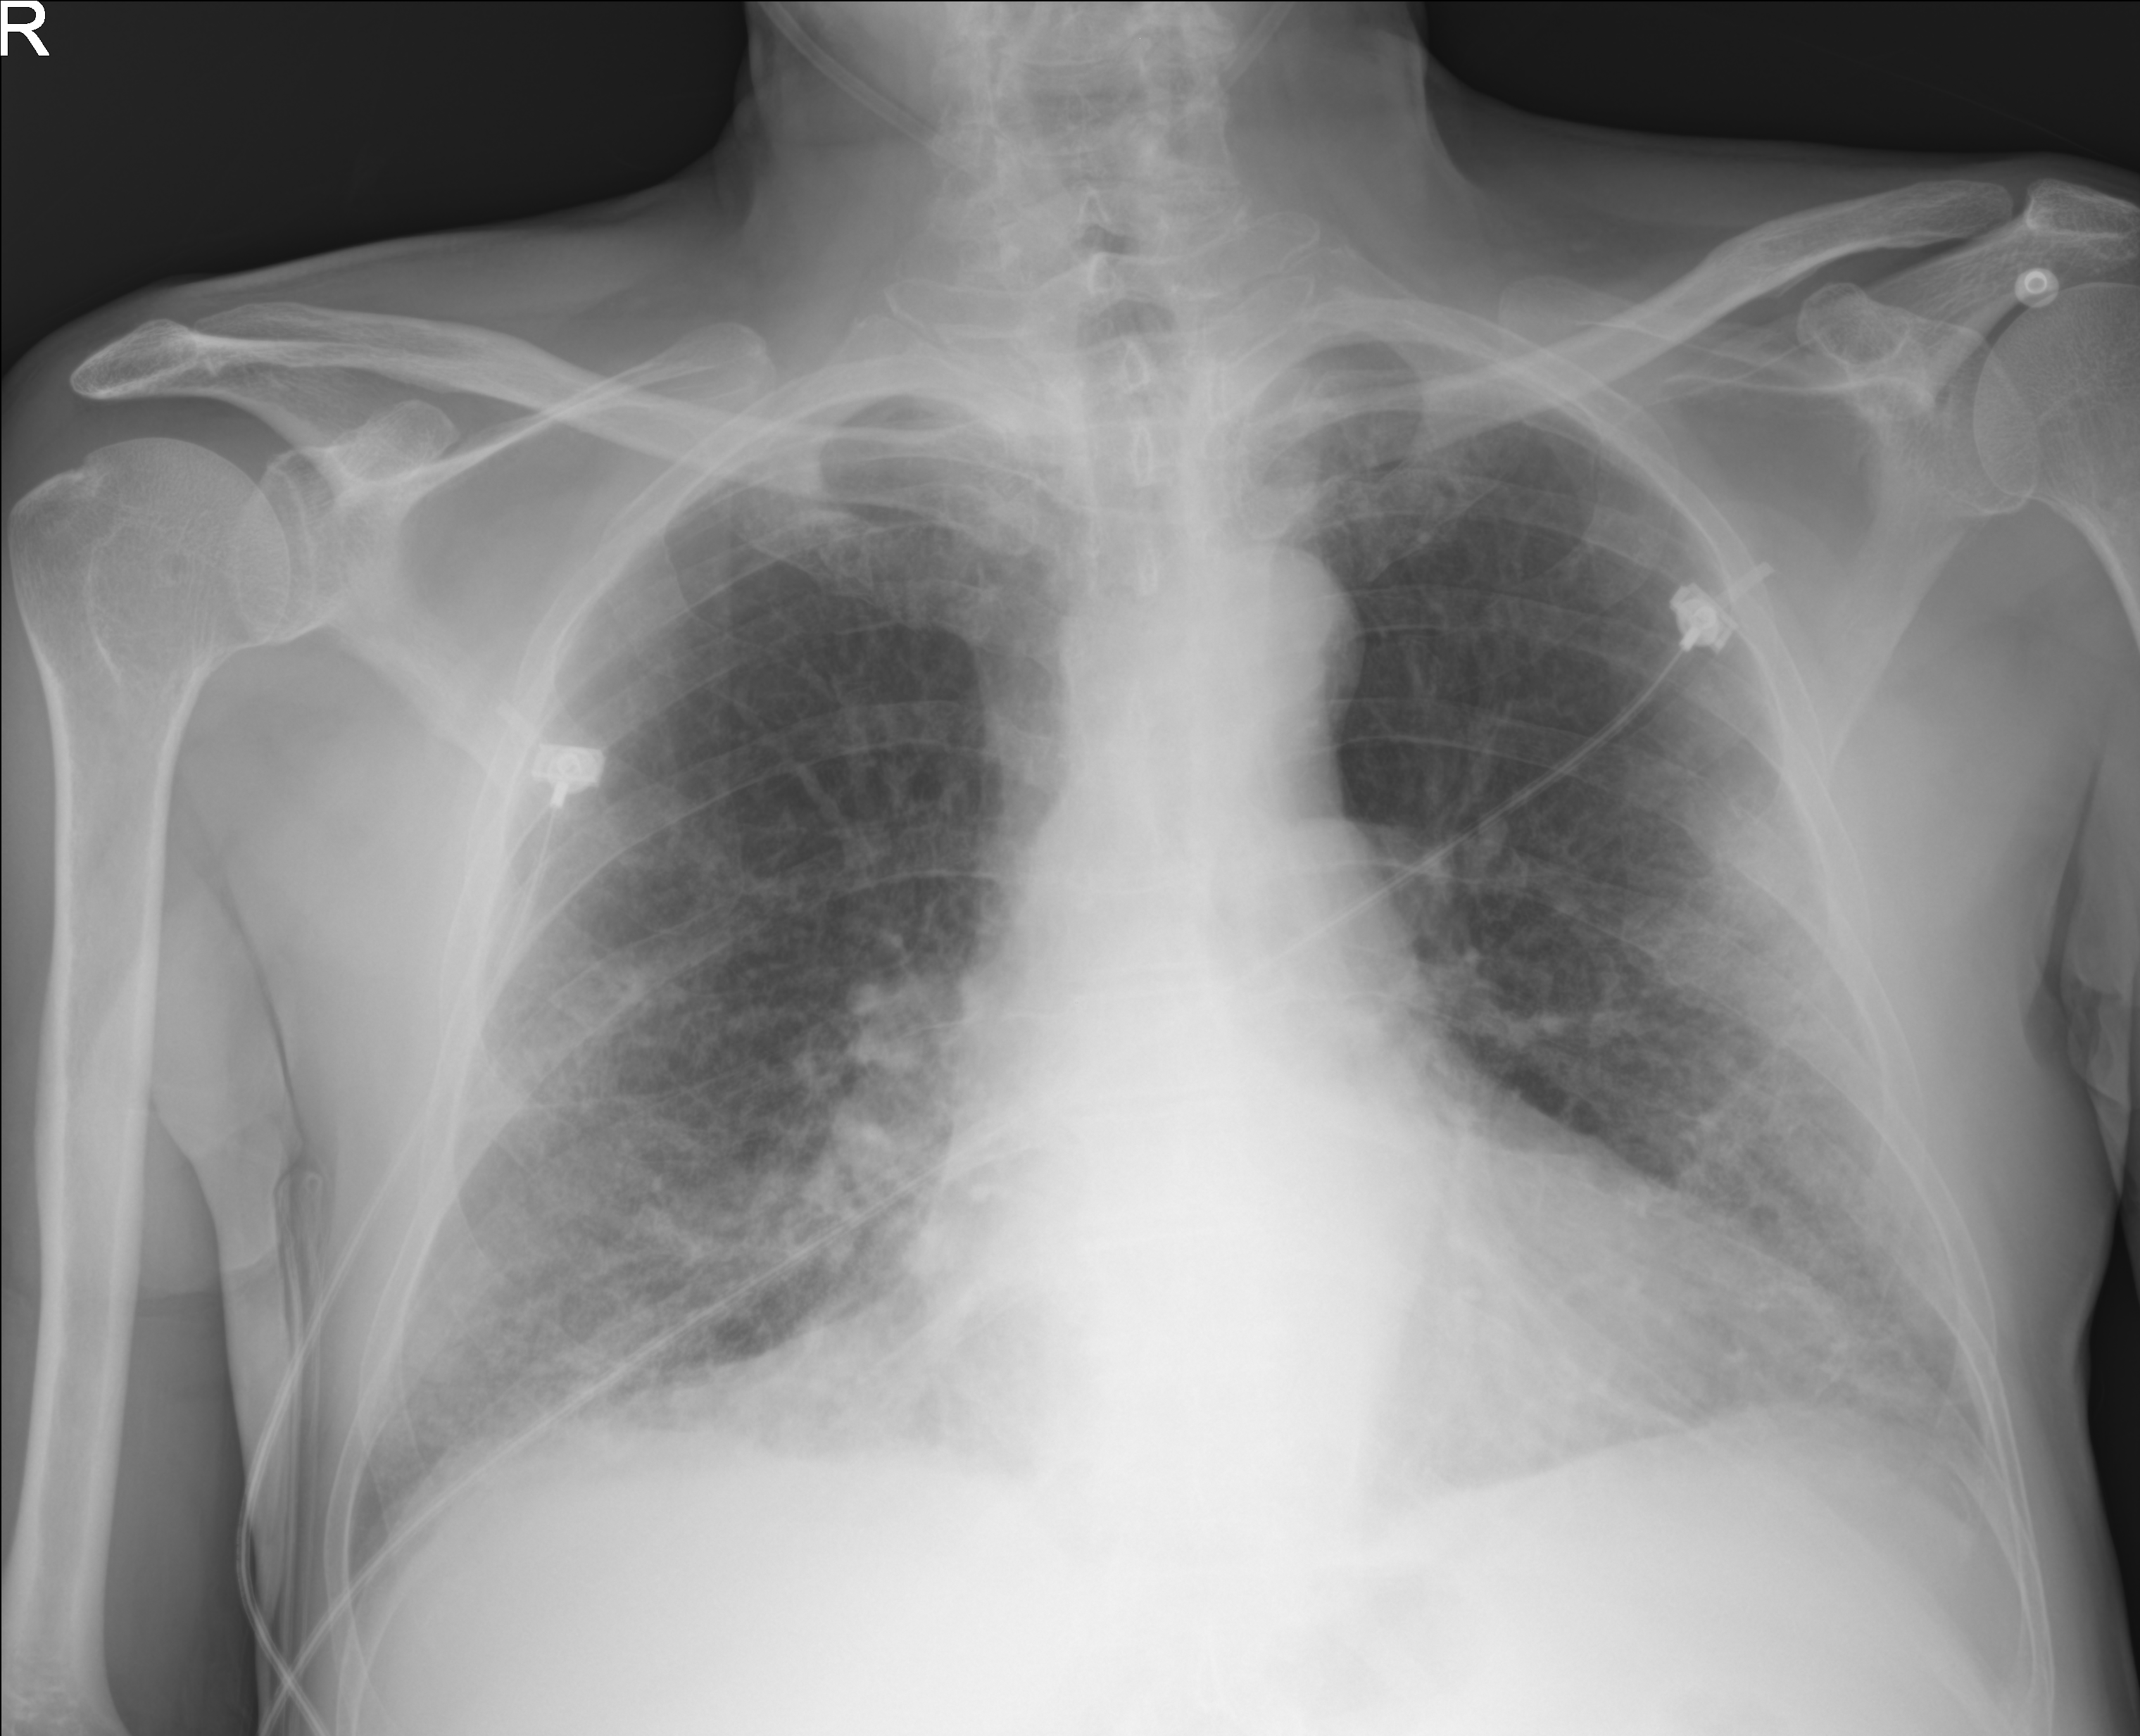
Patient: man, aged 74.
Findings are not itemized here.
Chest radiograph, AP (anteroposterior) view.
COVID-19 swab result:
Positive (virus detected).